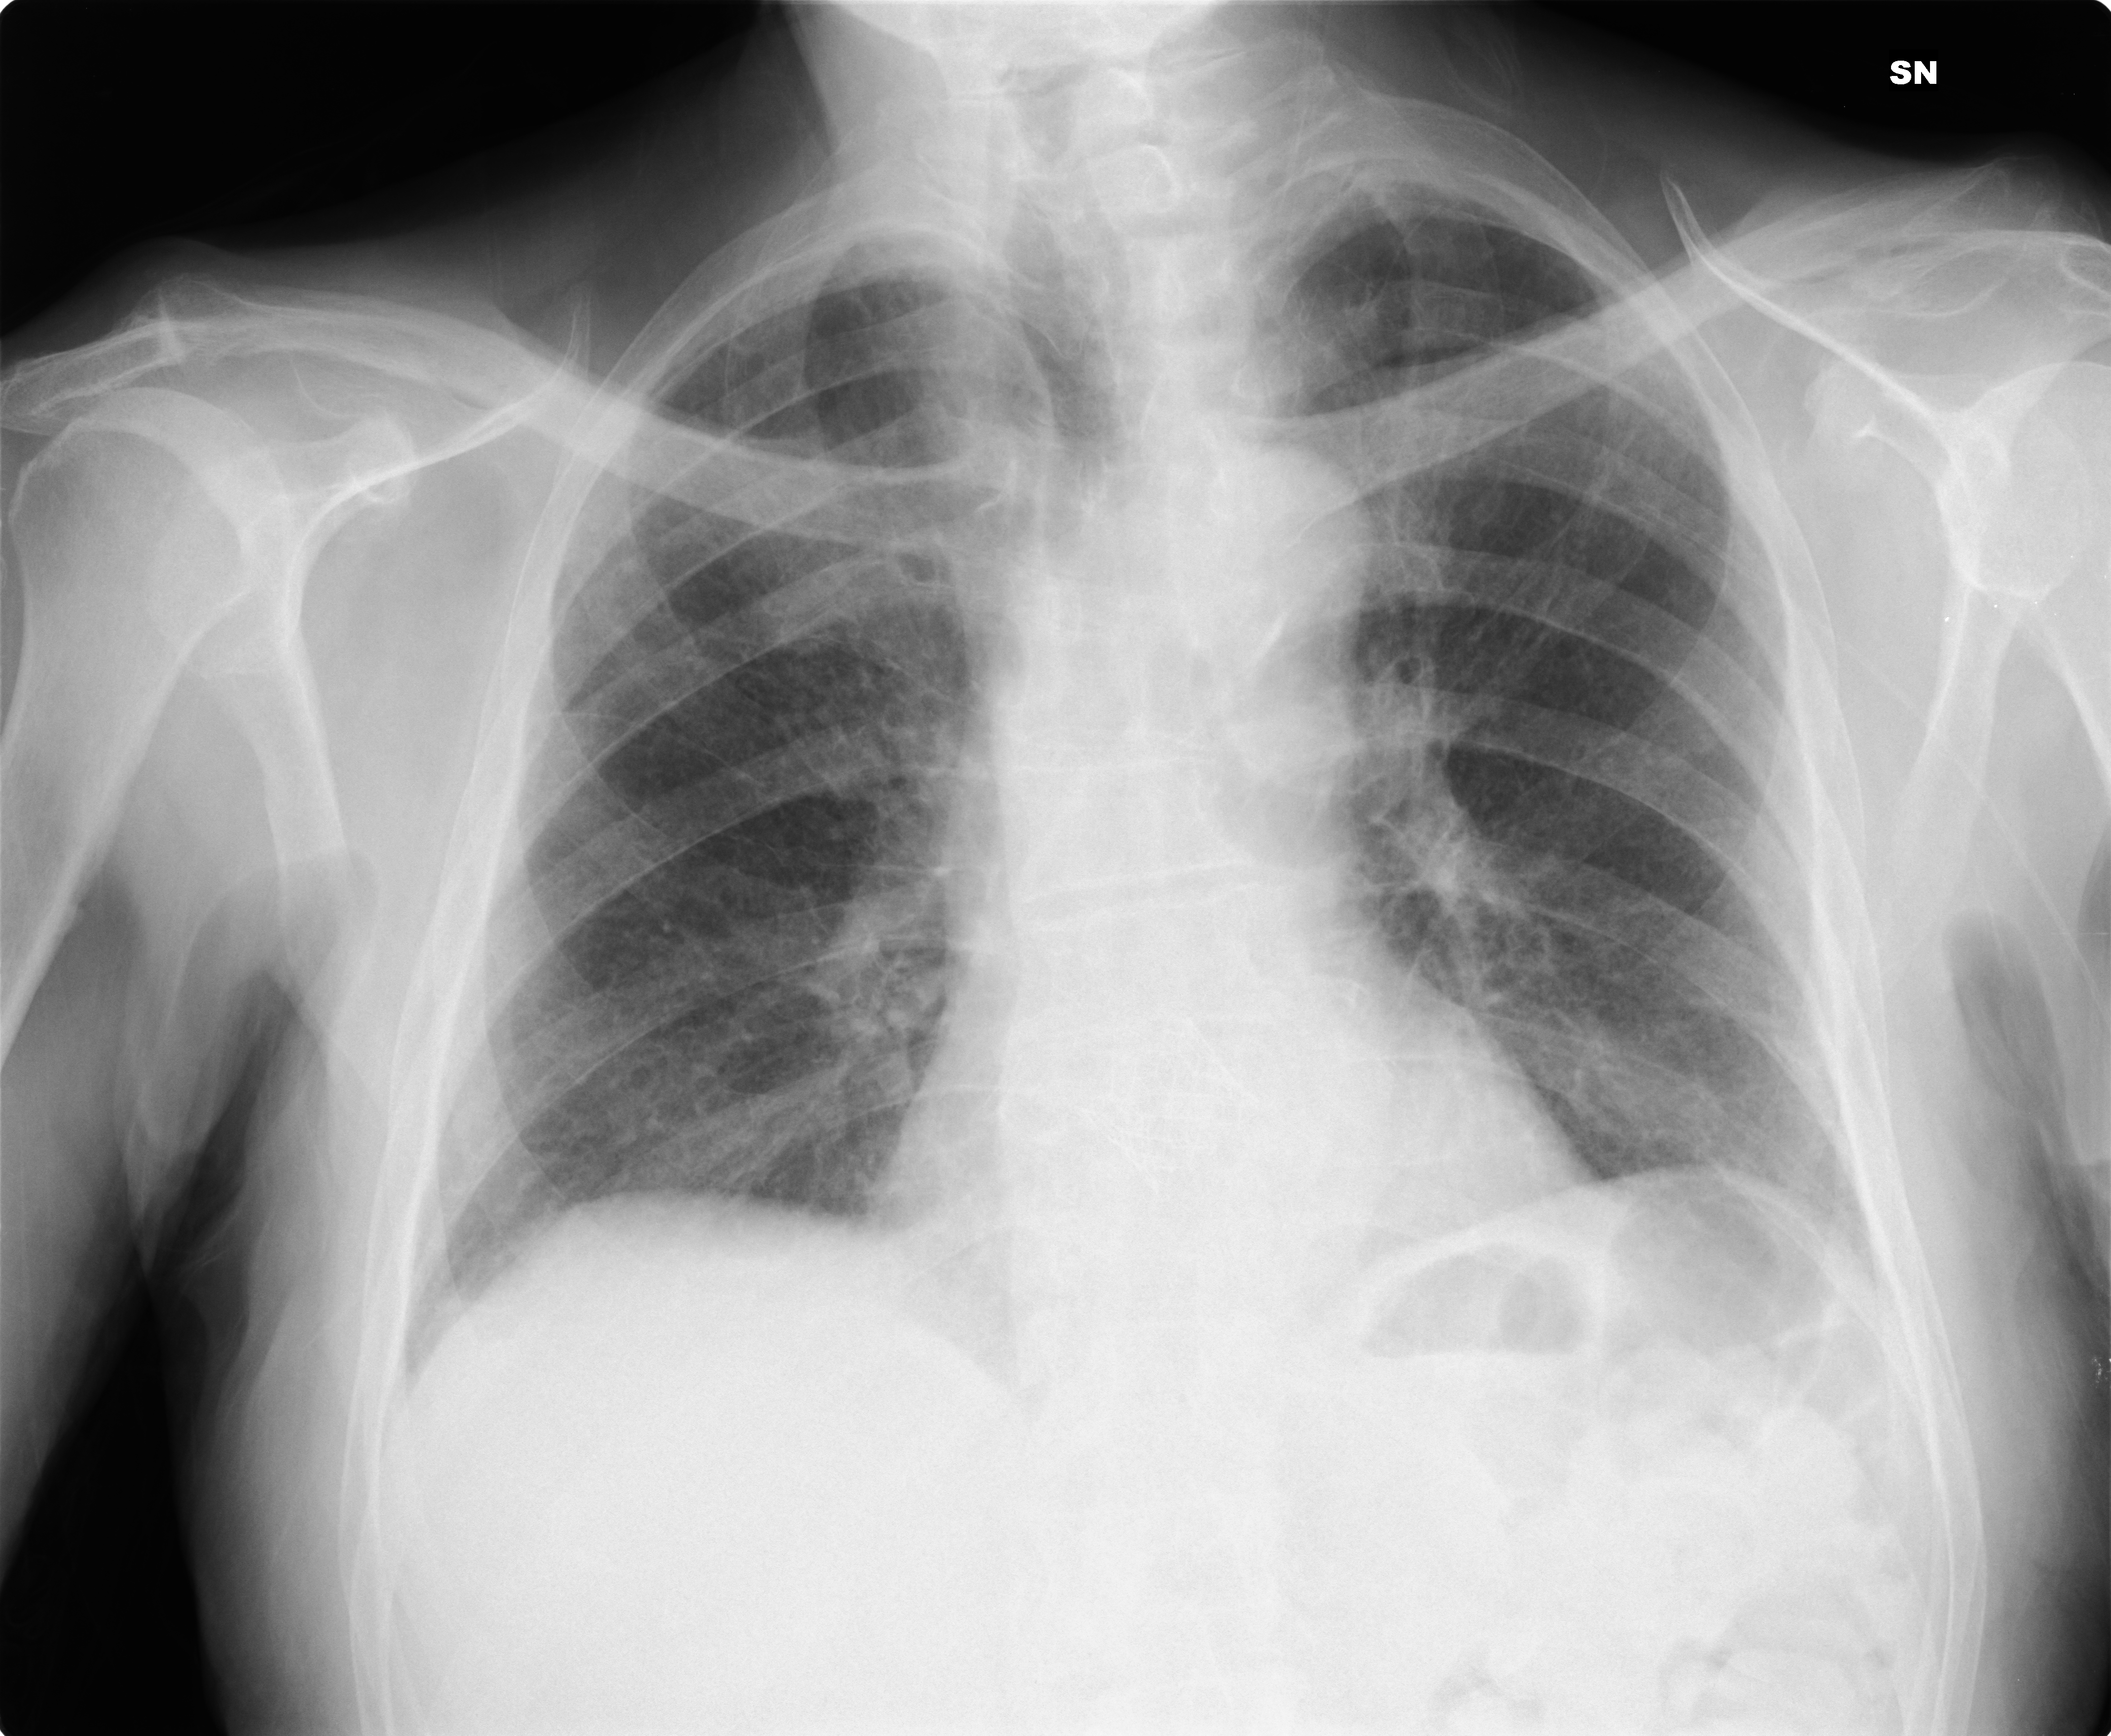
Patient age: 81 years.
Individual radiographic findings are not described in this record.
{"exam": "chest radiograph", "sex": "male", "covid19_swab": "positive (virus detected)", "radiologist_review": "no apparent lung finding recorded"}